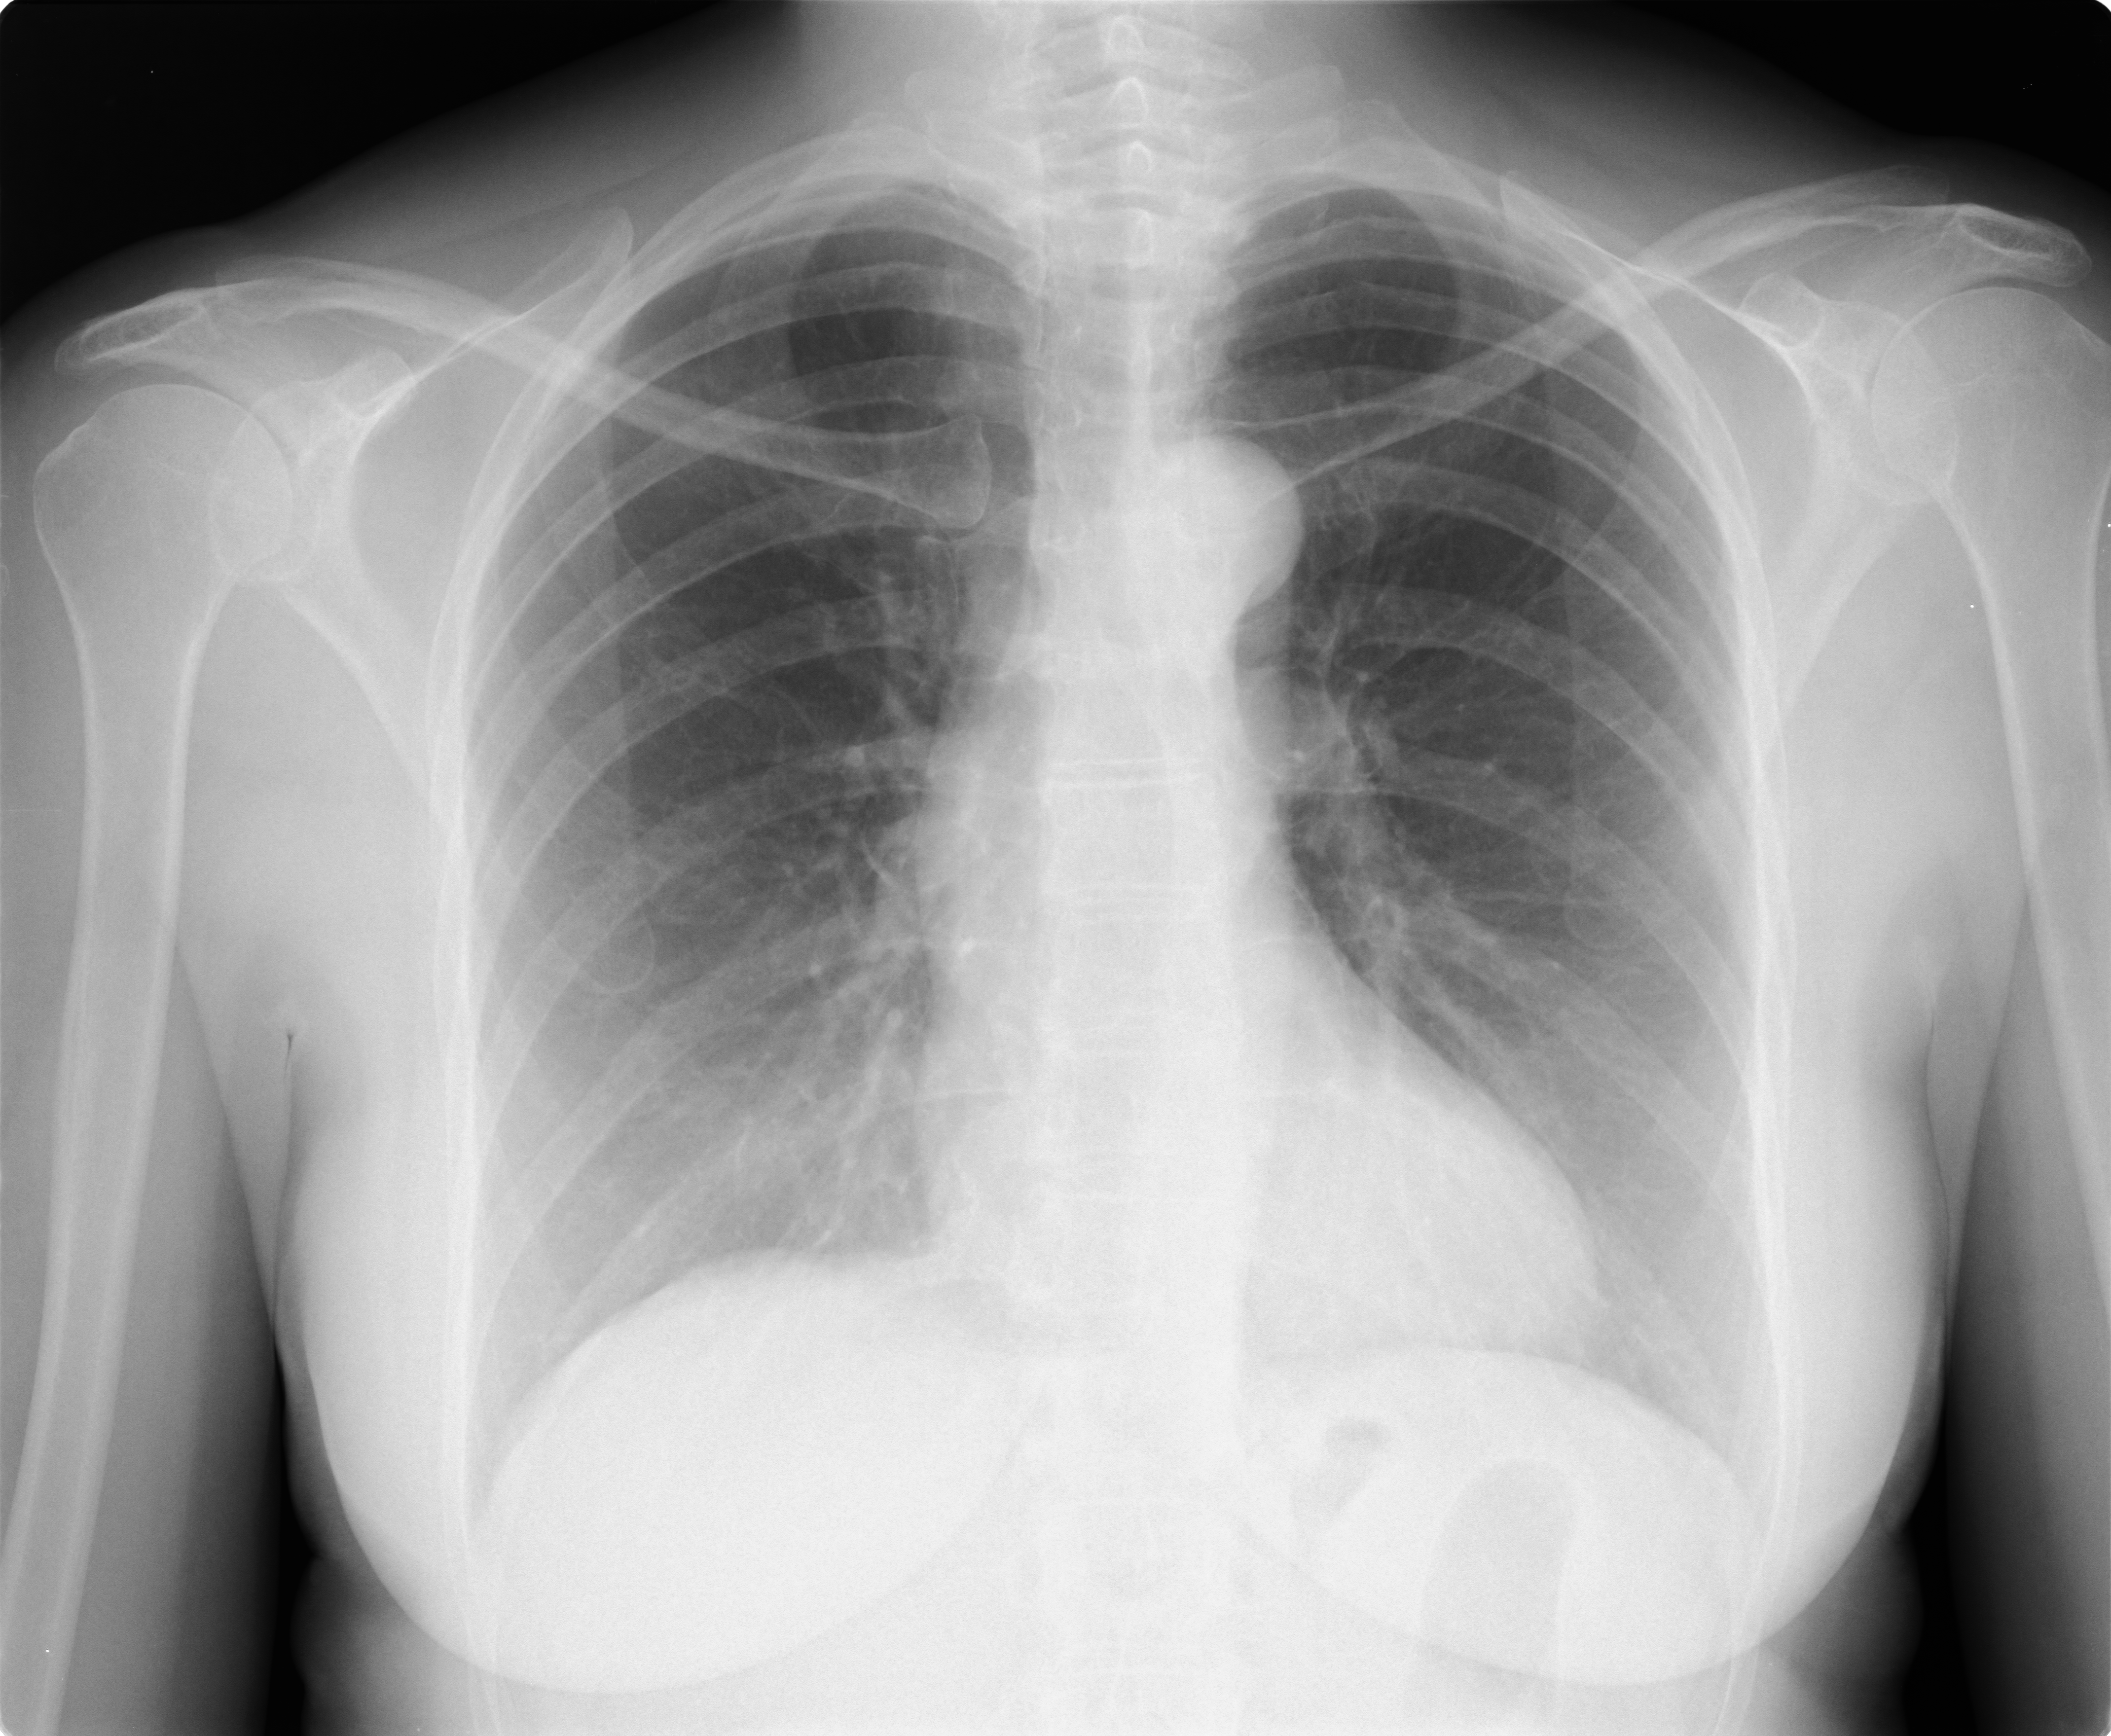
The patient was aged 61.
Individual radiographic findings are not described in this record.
Study: CXR
Patient sex: female
Radiologists' label: no apparent lung pathology
SARS-CoV-2 swab result: negative